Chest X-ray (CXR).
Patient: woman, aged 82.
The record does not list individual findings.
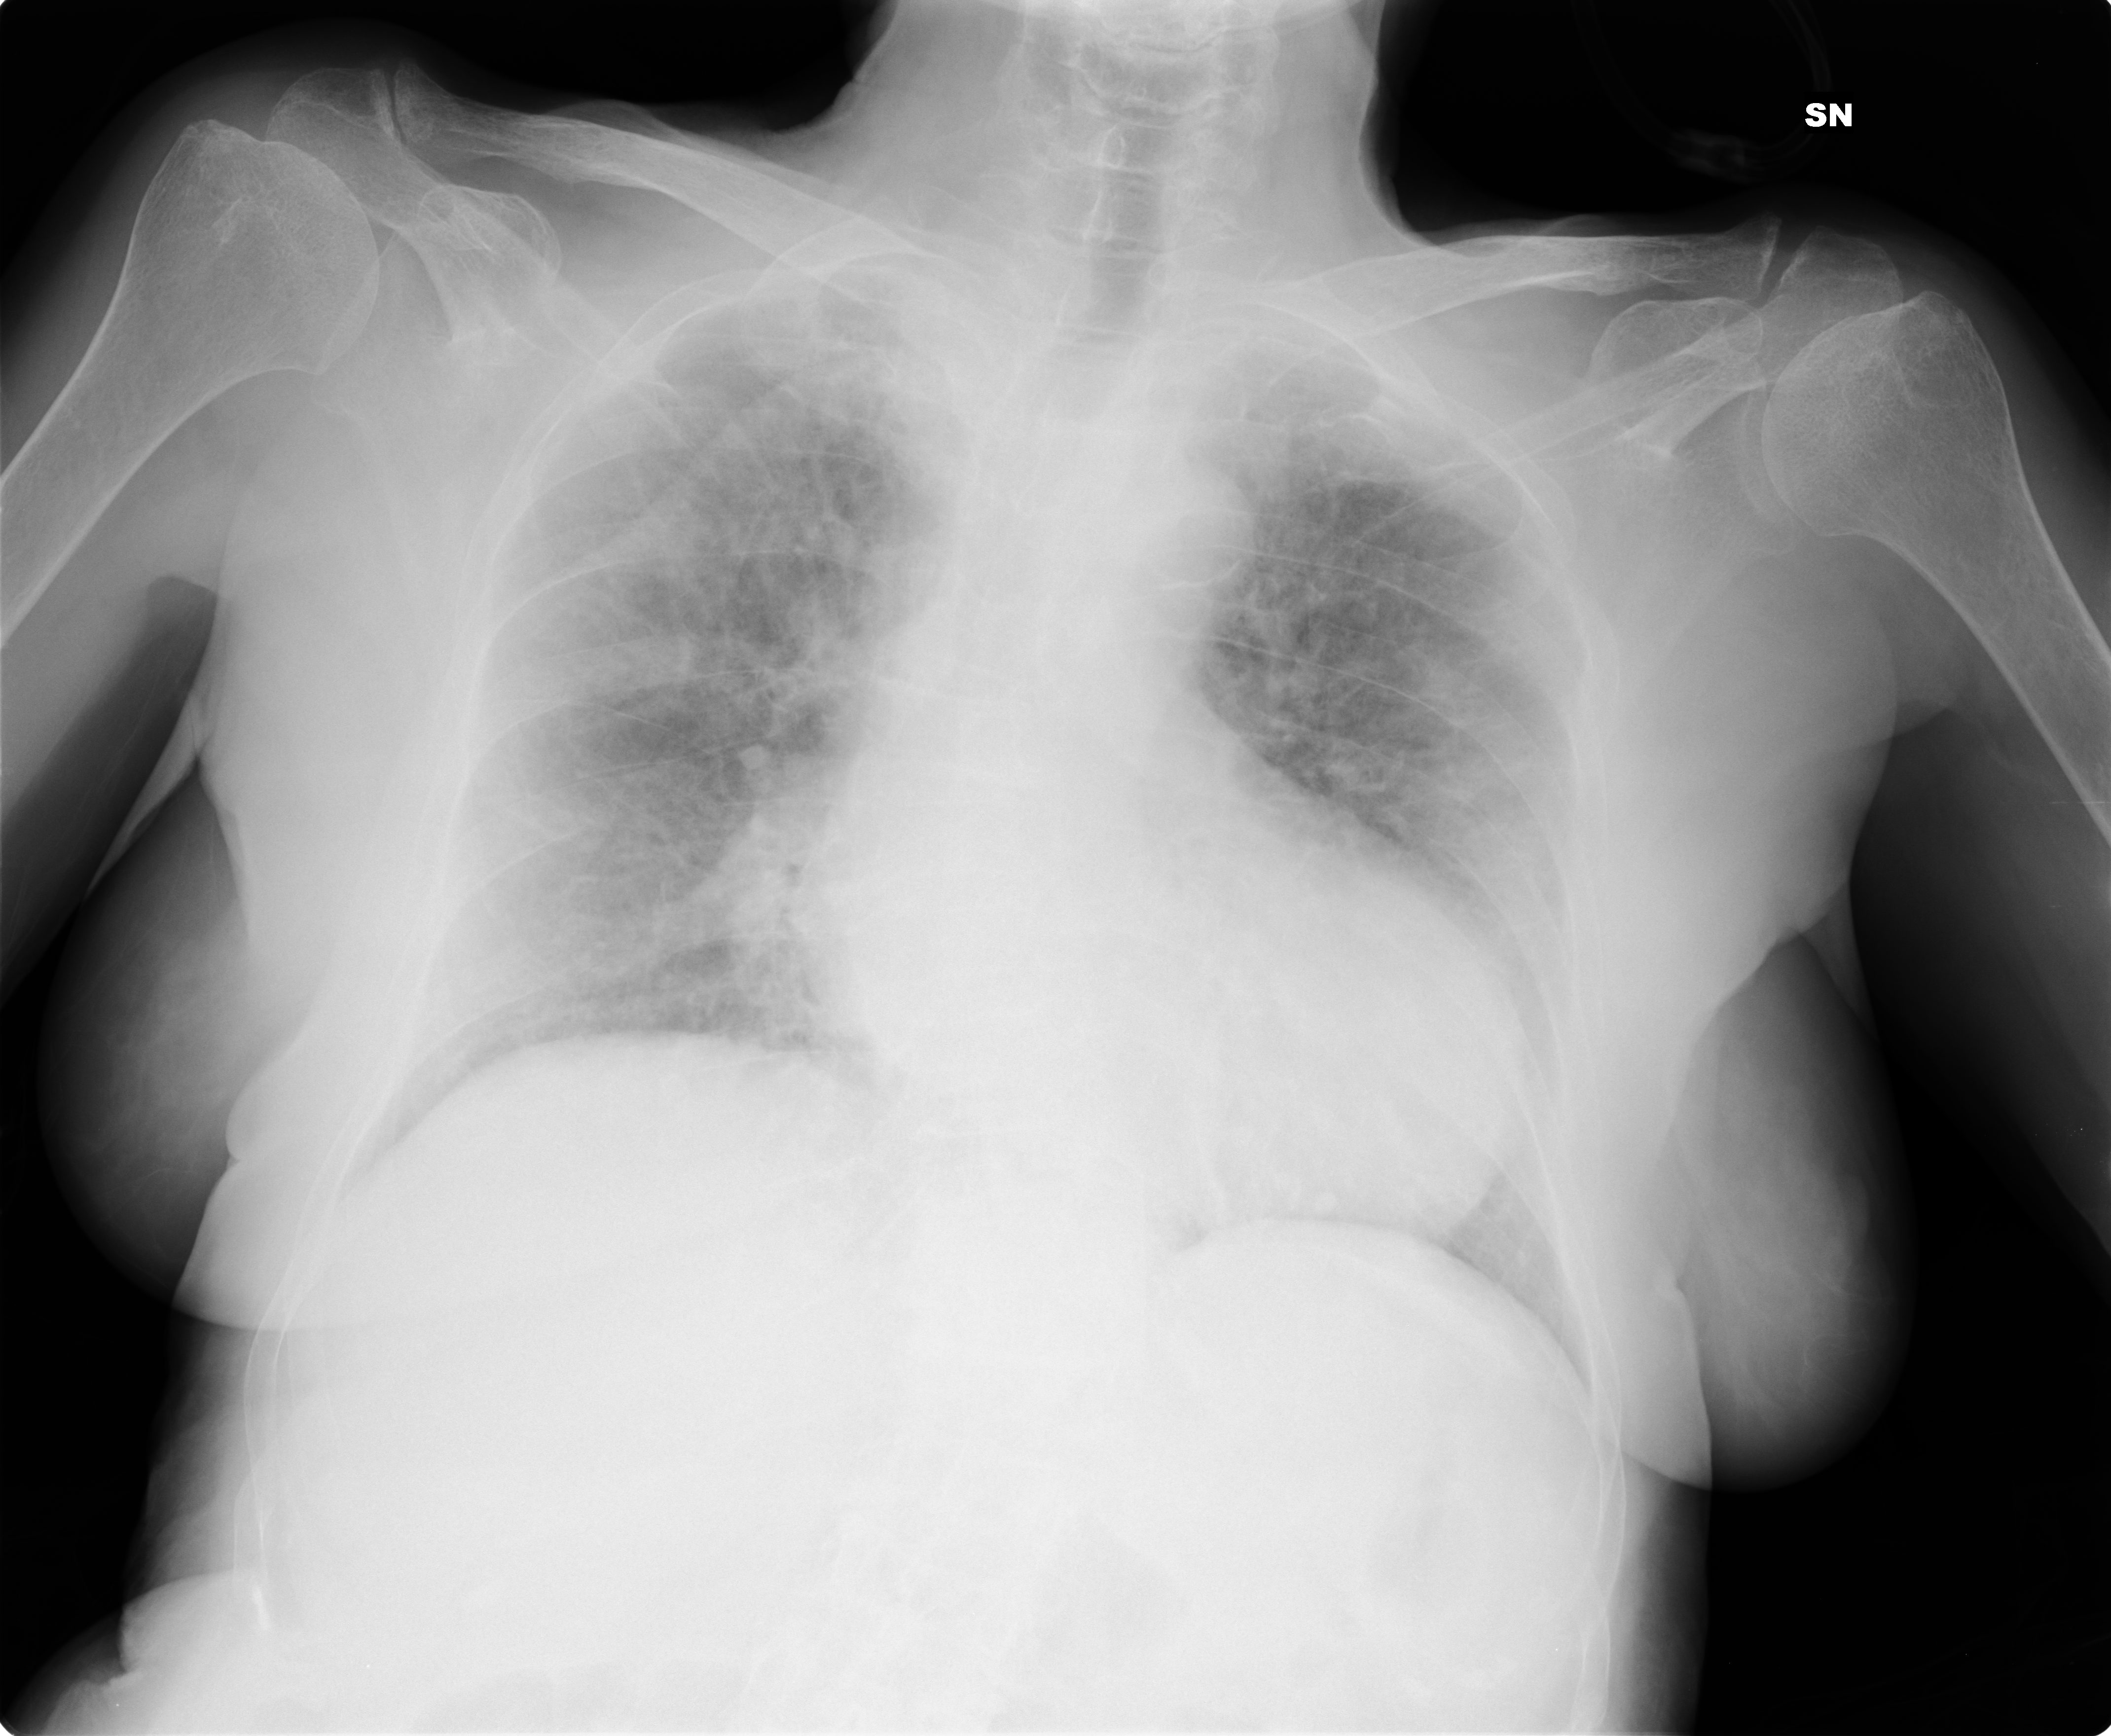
A nasopharyngeal swab confirmed SARS-CoV-2 infection in this patient.